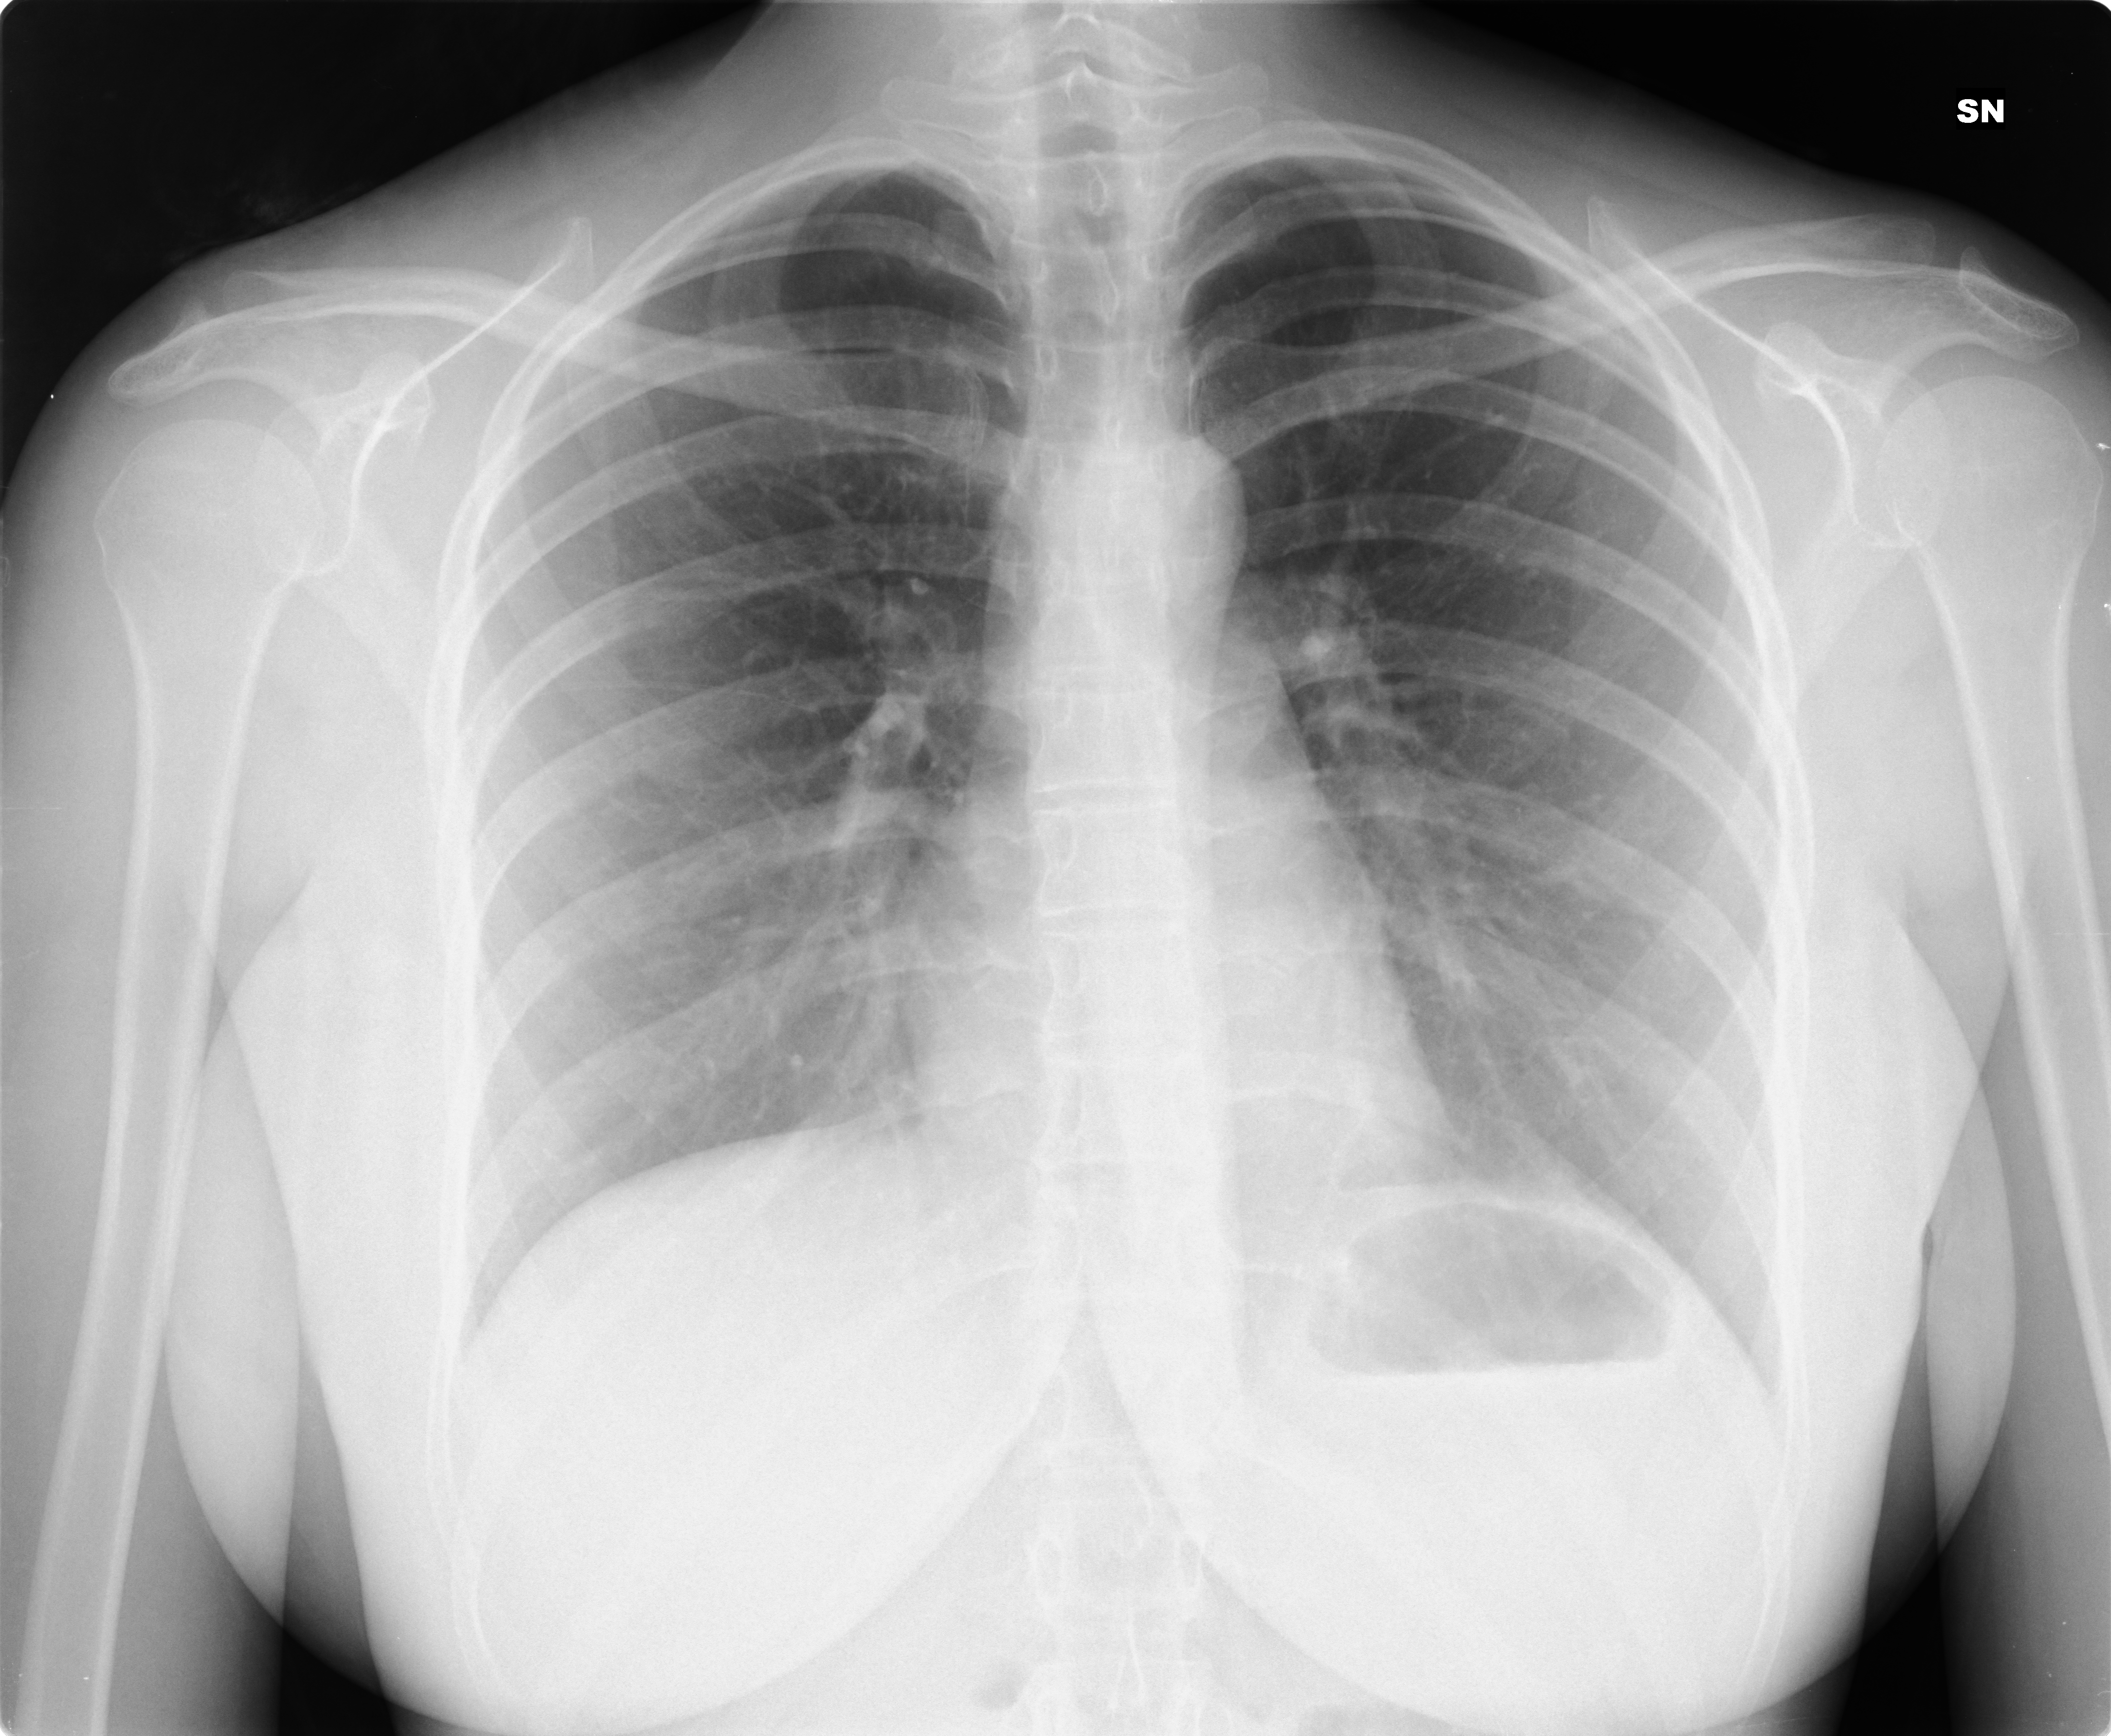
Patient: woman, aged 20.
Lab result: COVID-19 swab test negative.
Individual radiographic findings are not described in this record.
Radiograph of the thorax.
Radiologists recorded no apparent lung abnormality.